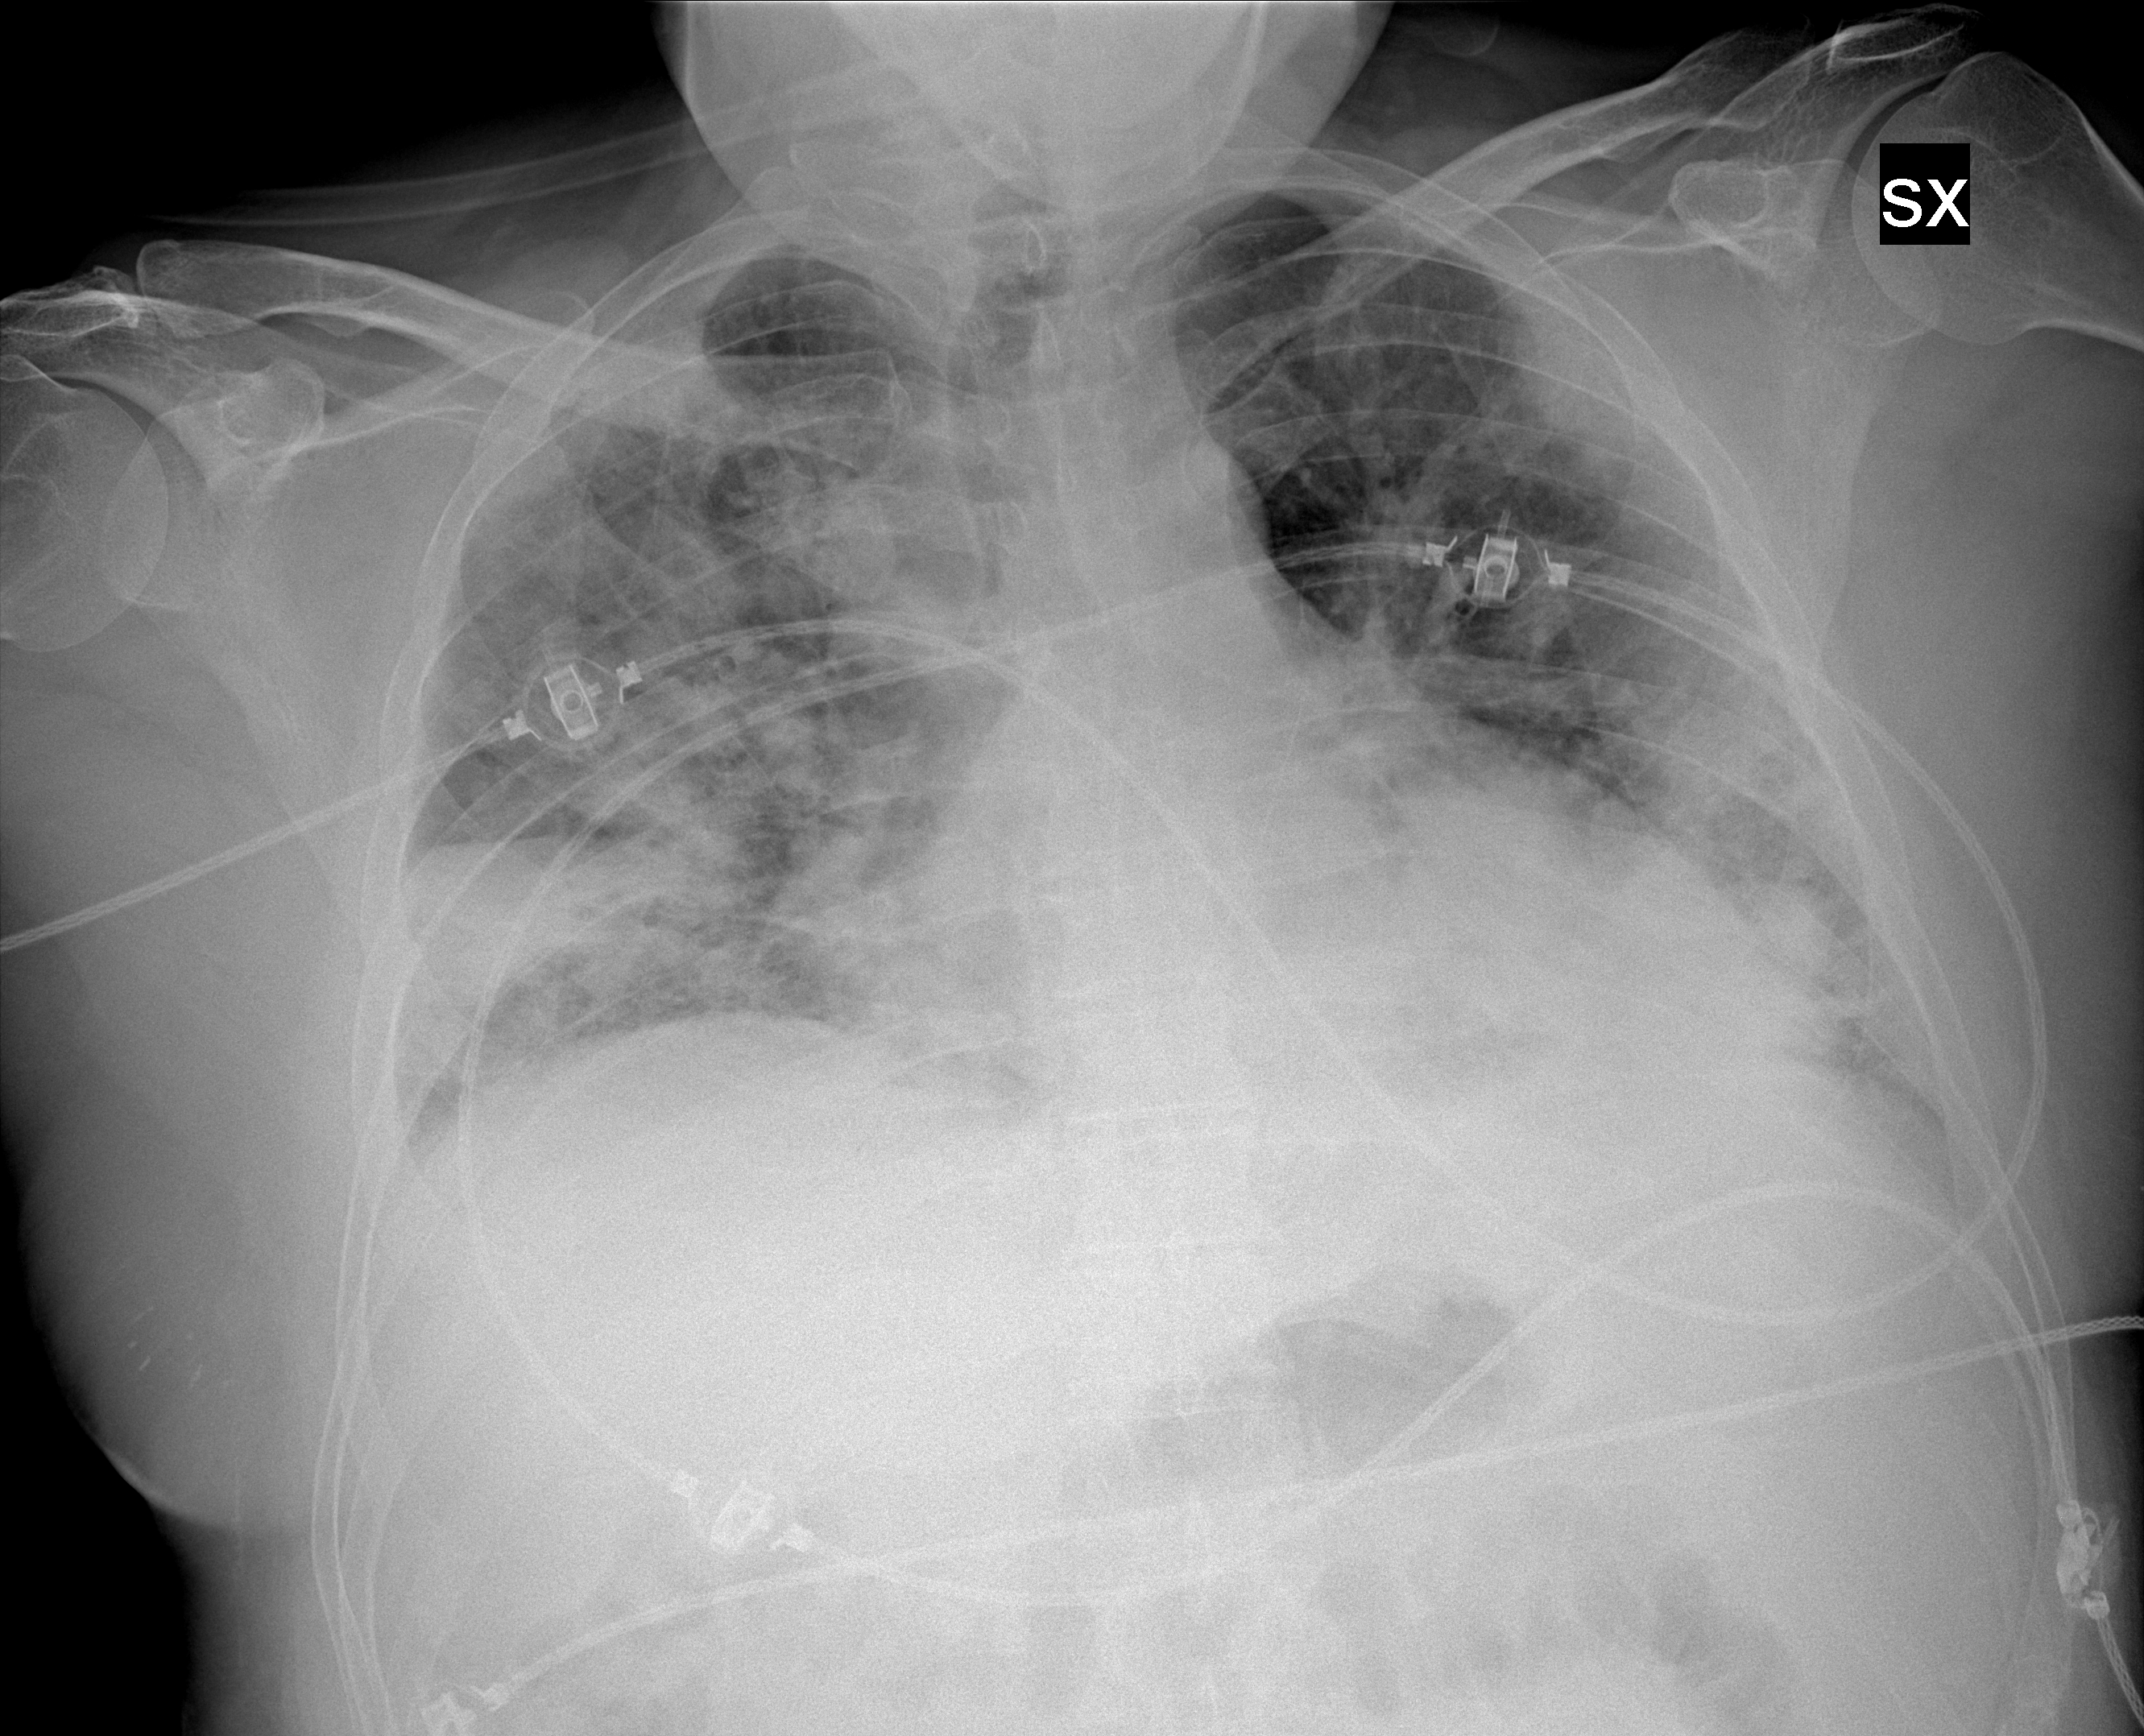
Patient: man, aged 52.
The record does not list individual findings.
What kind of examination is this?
Plain film of the chest, AP (anteroposterior) view.
The nasopharyngeal swab was positive for SARS-CoV-2.
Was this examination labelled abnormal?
Yes. On radiologist review, at least one radiological finding was present.